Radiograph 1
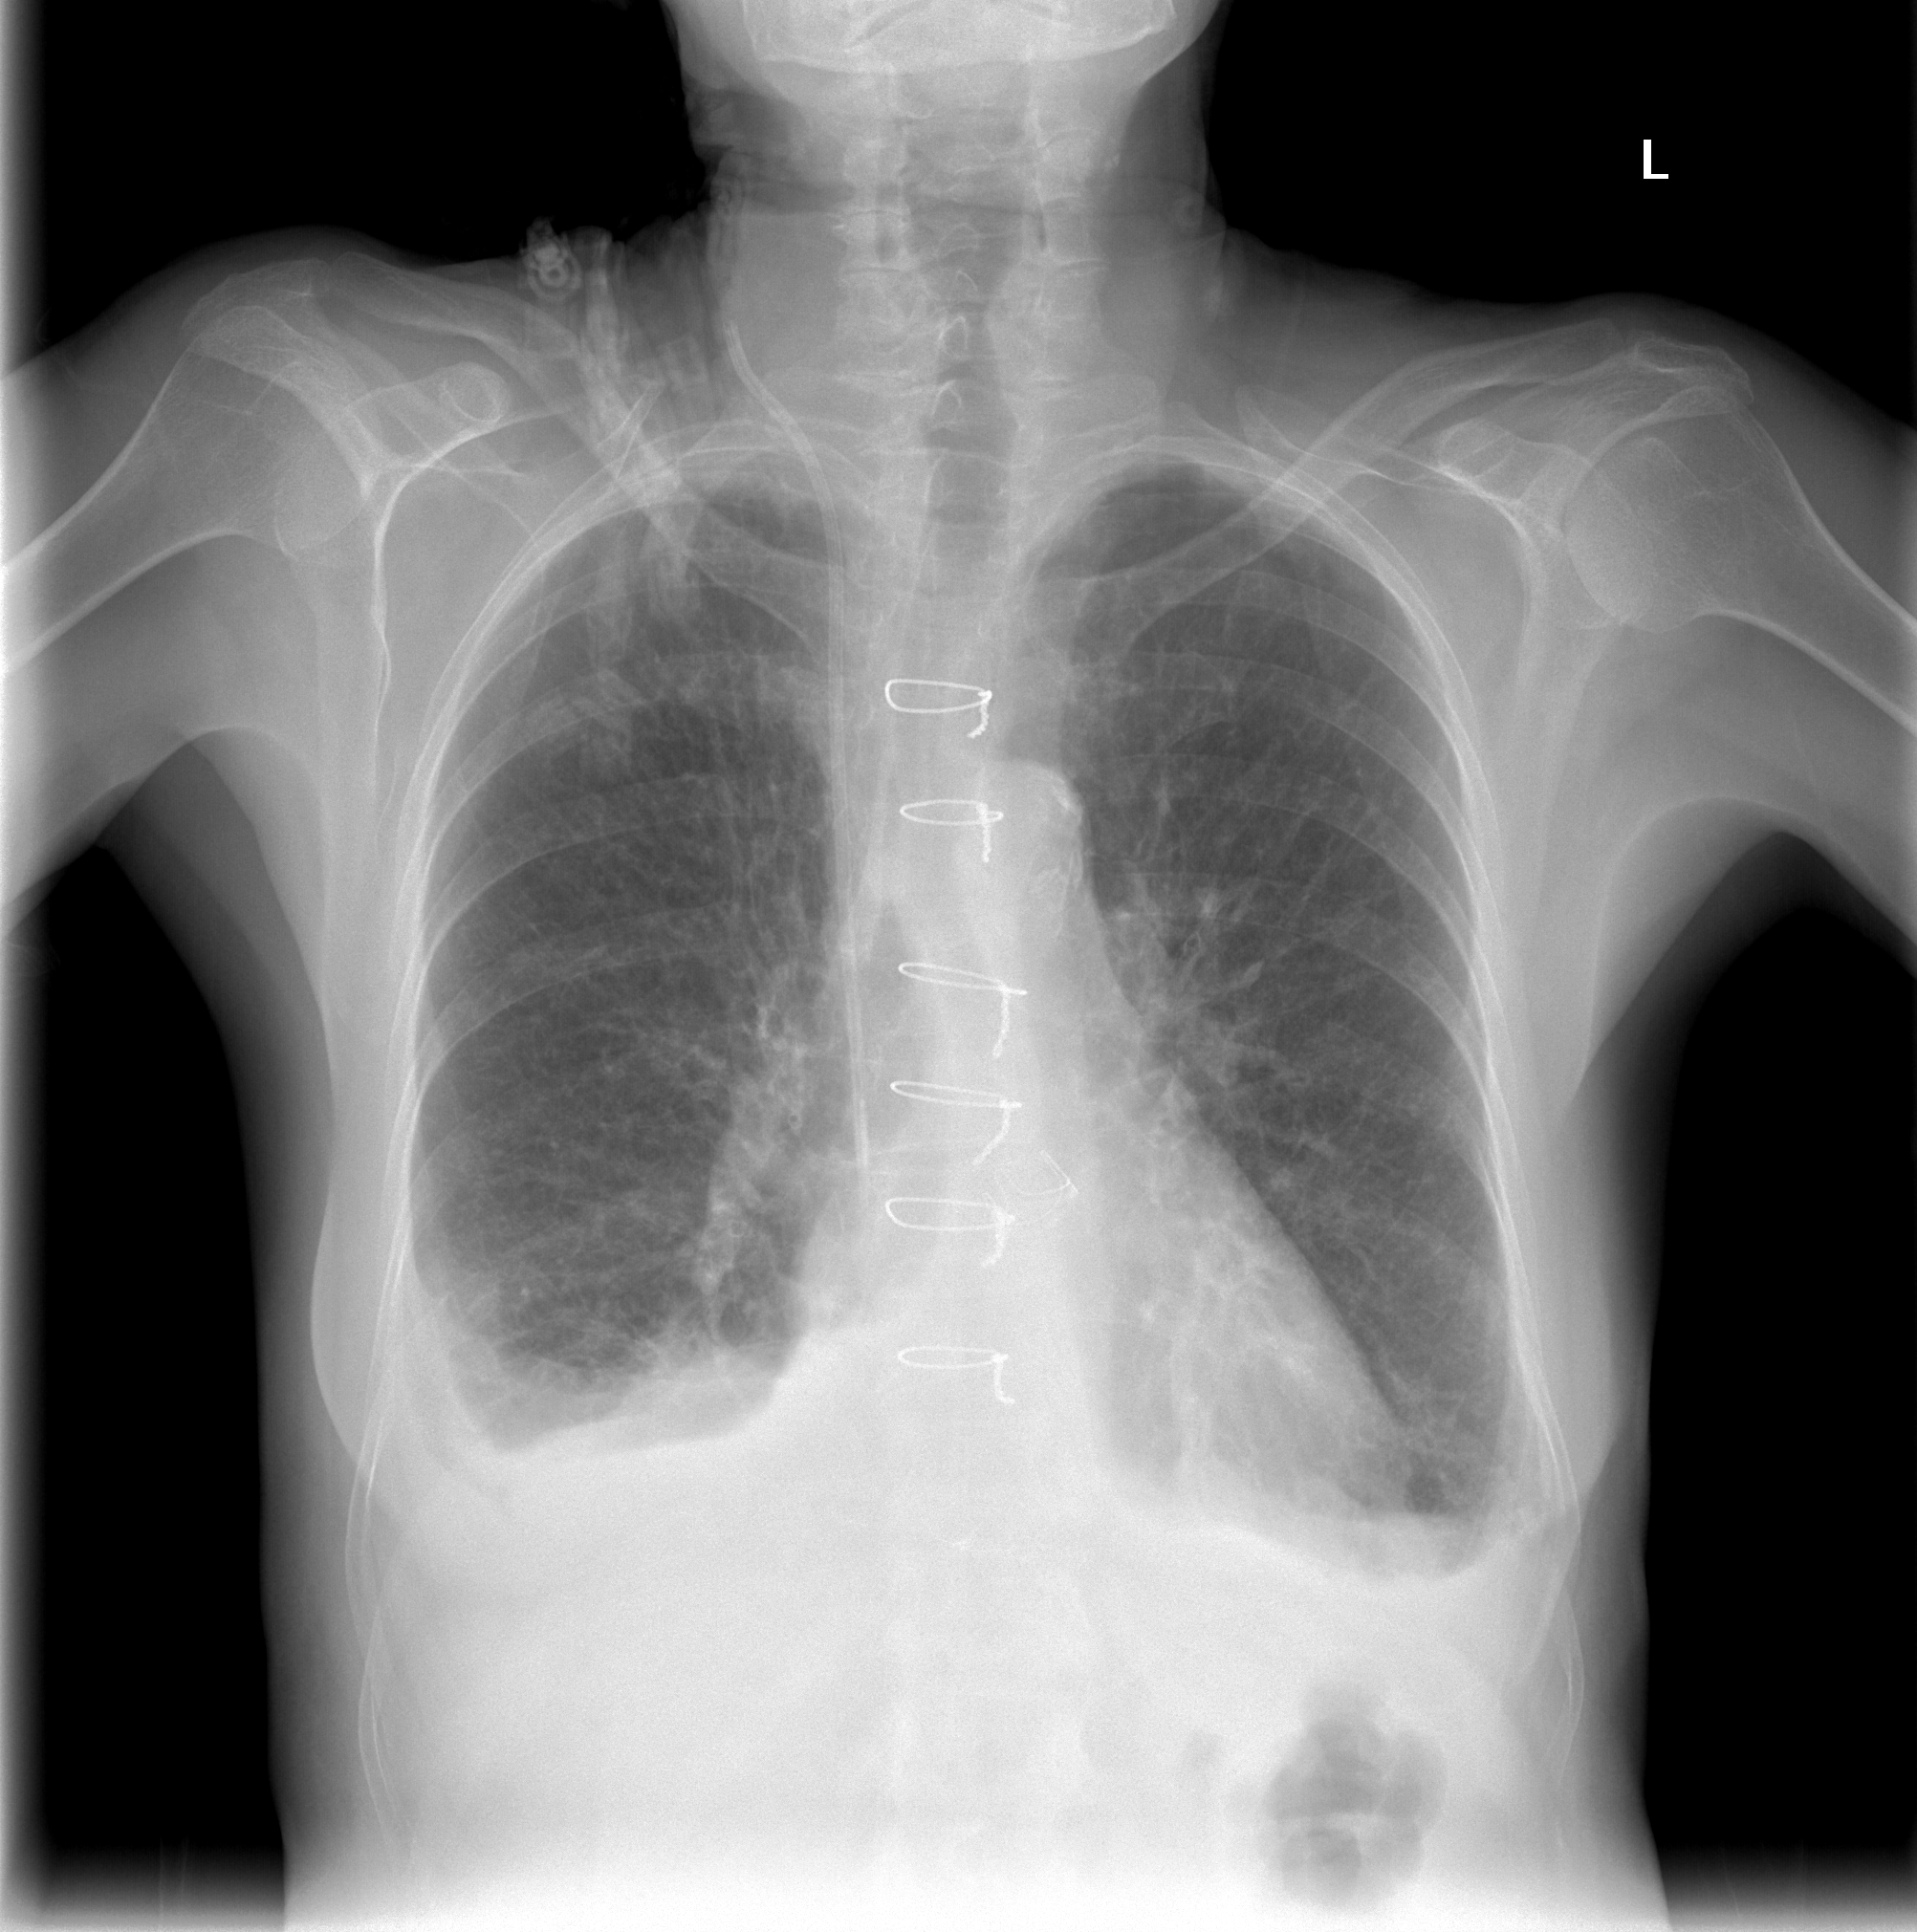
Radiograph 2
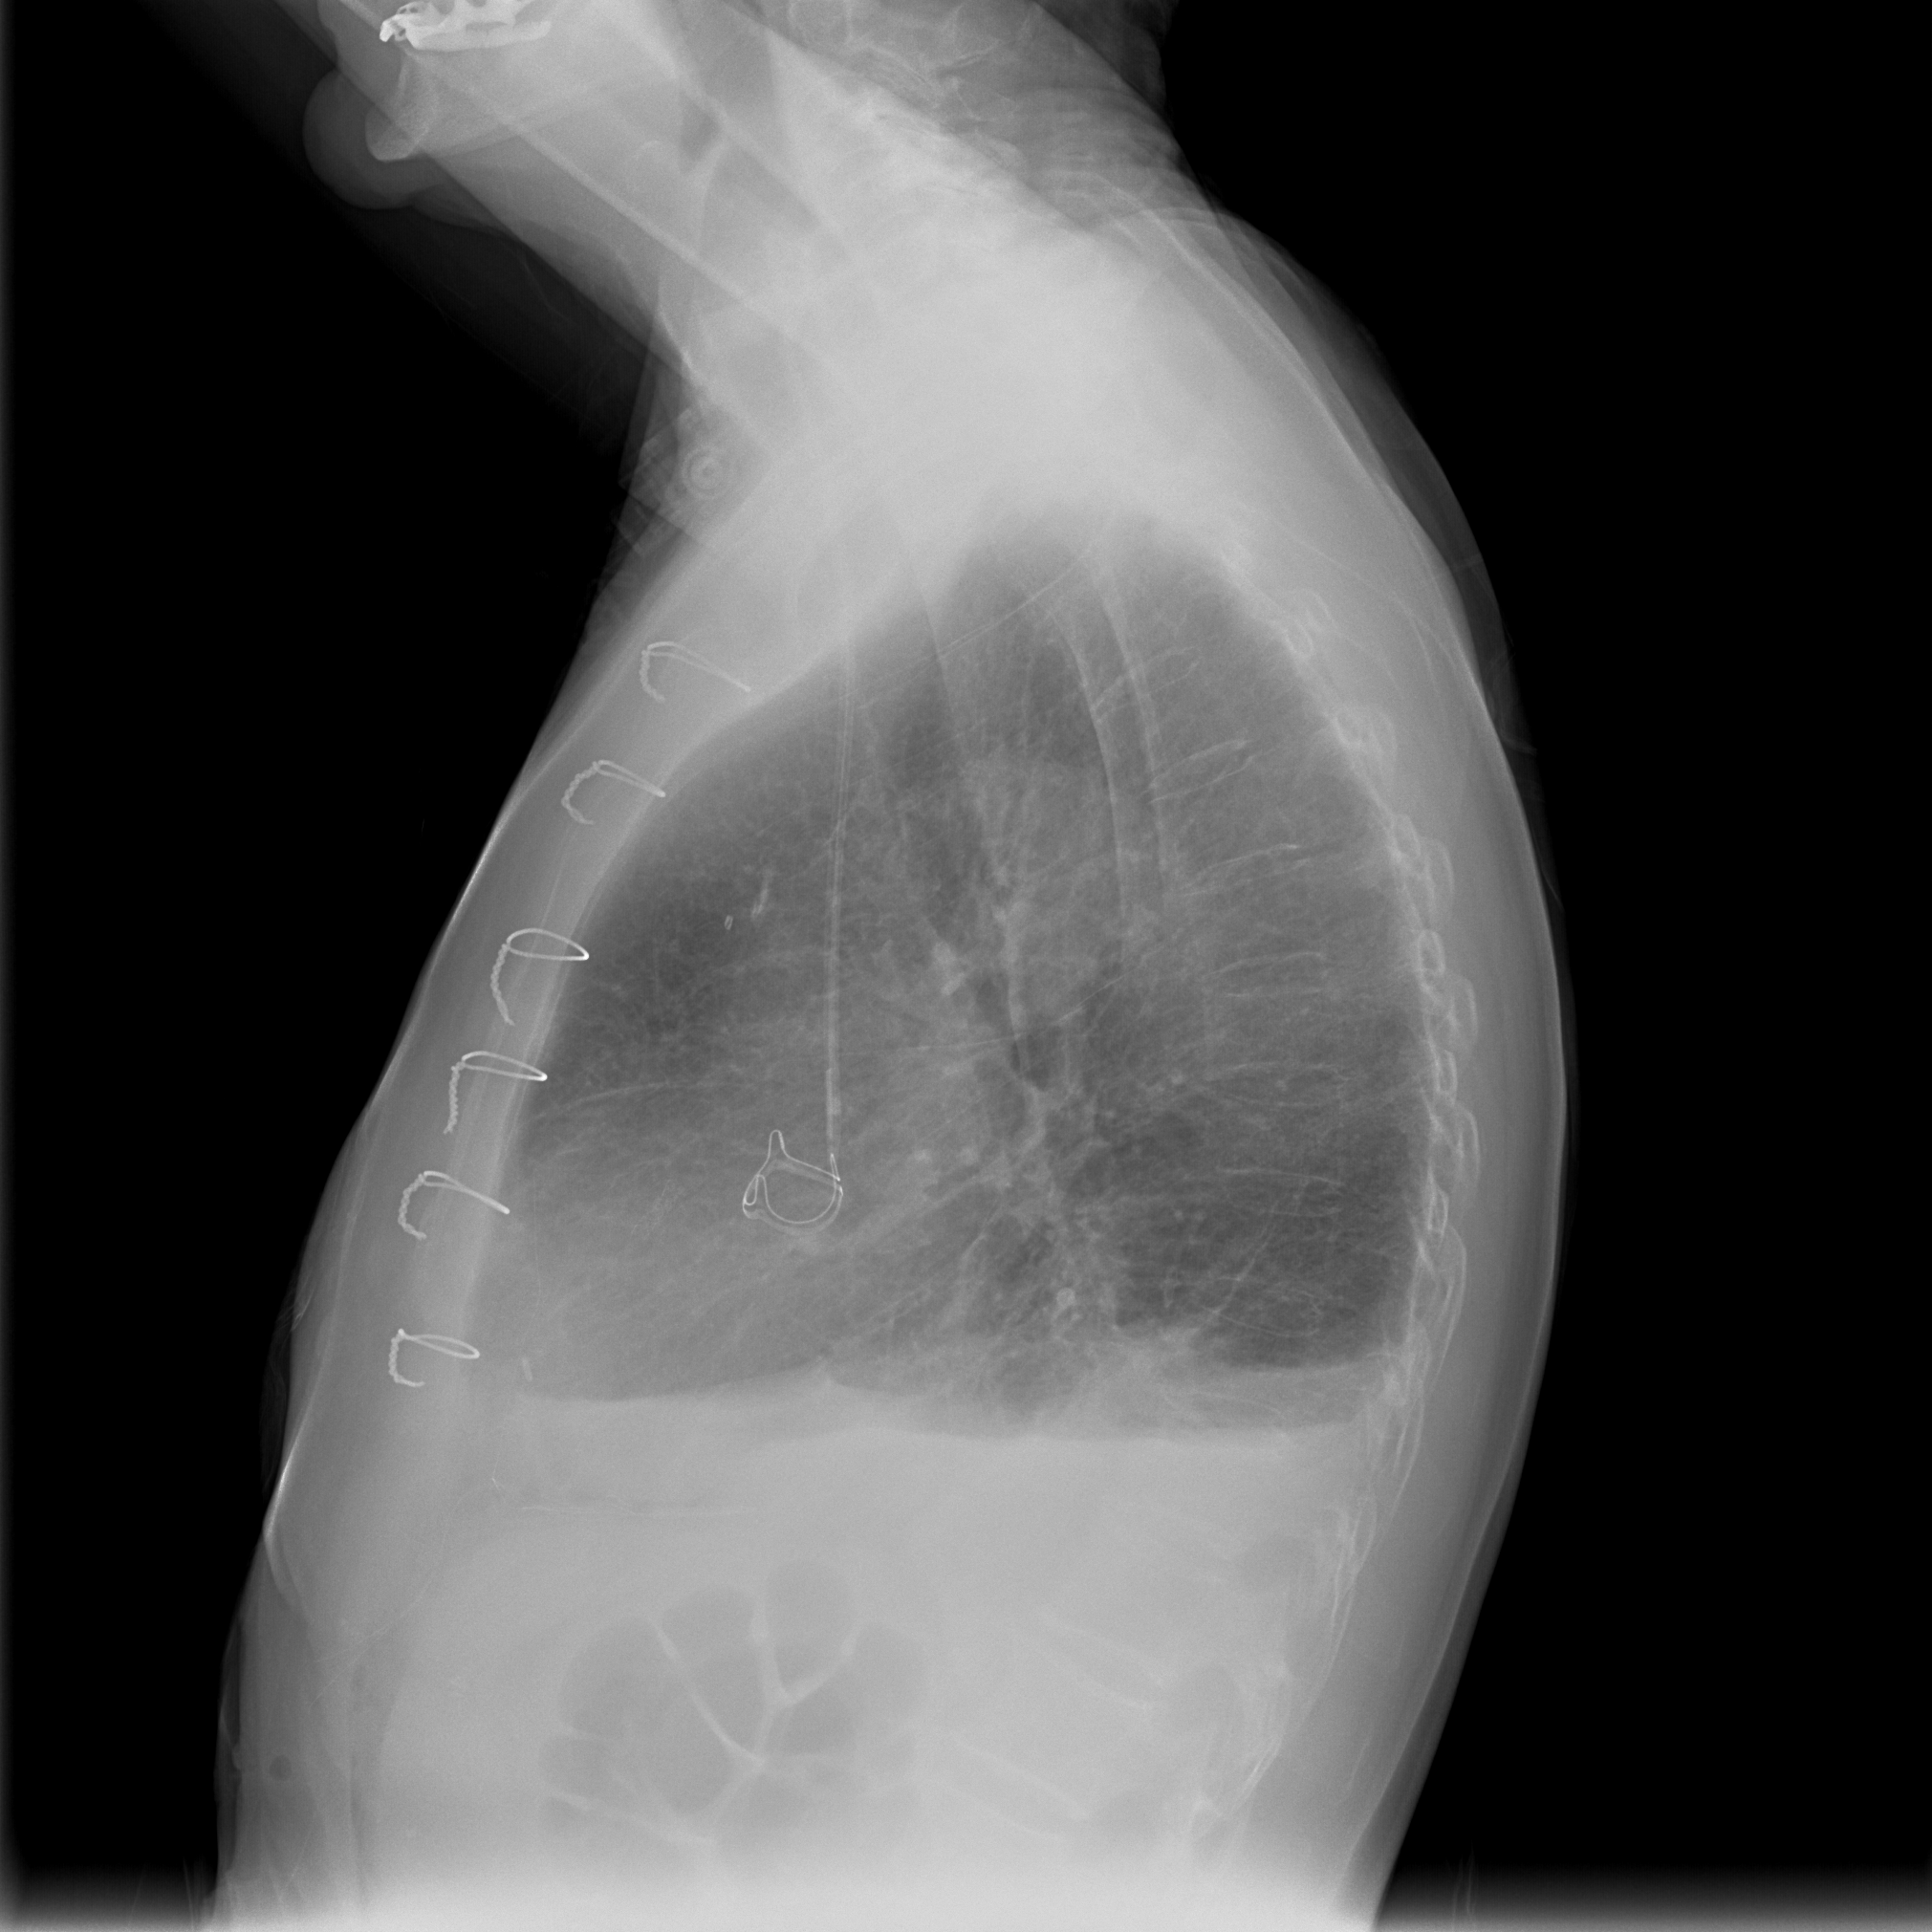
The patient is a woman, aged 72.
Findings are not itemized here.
Chest radiographs from one examination: PA (Radiograph 1), lateral (Radiograph 2).
The patient's COVID-19 swab test came back positive.